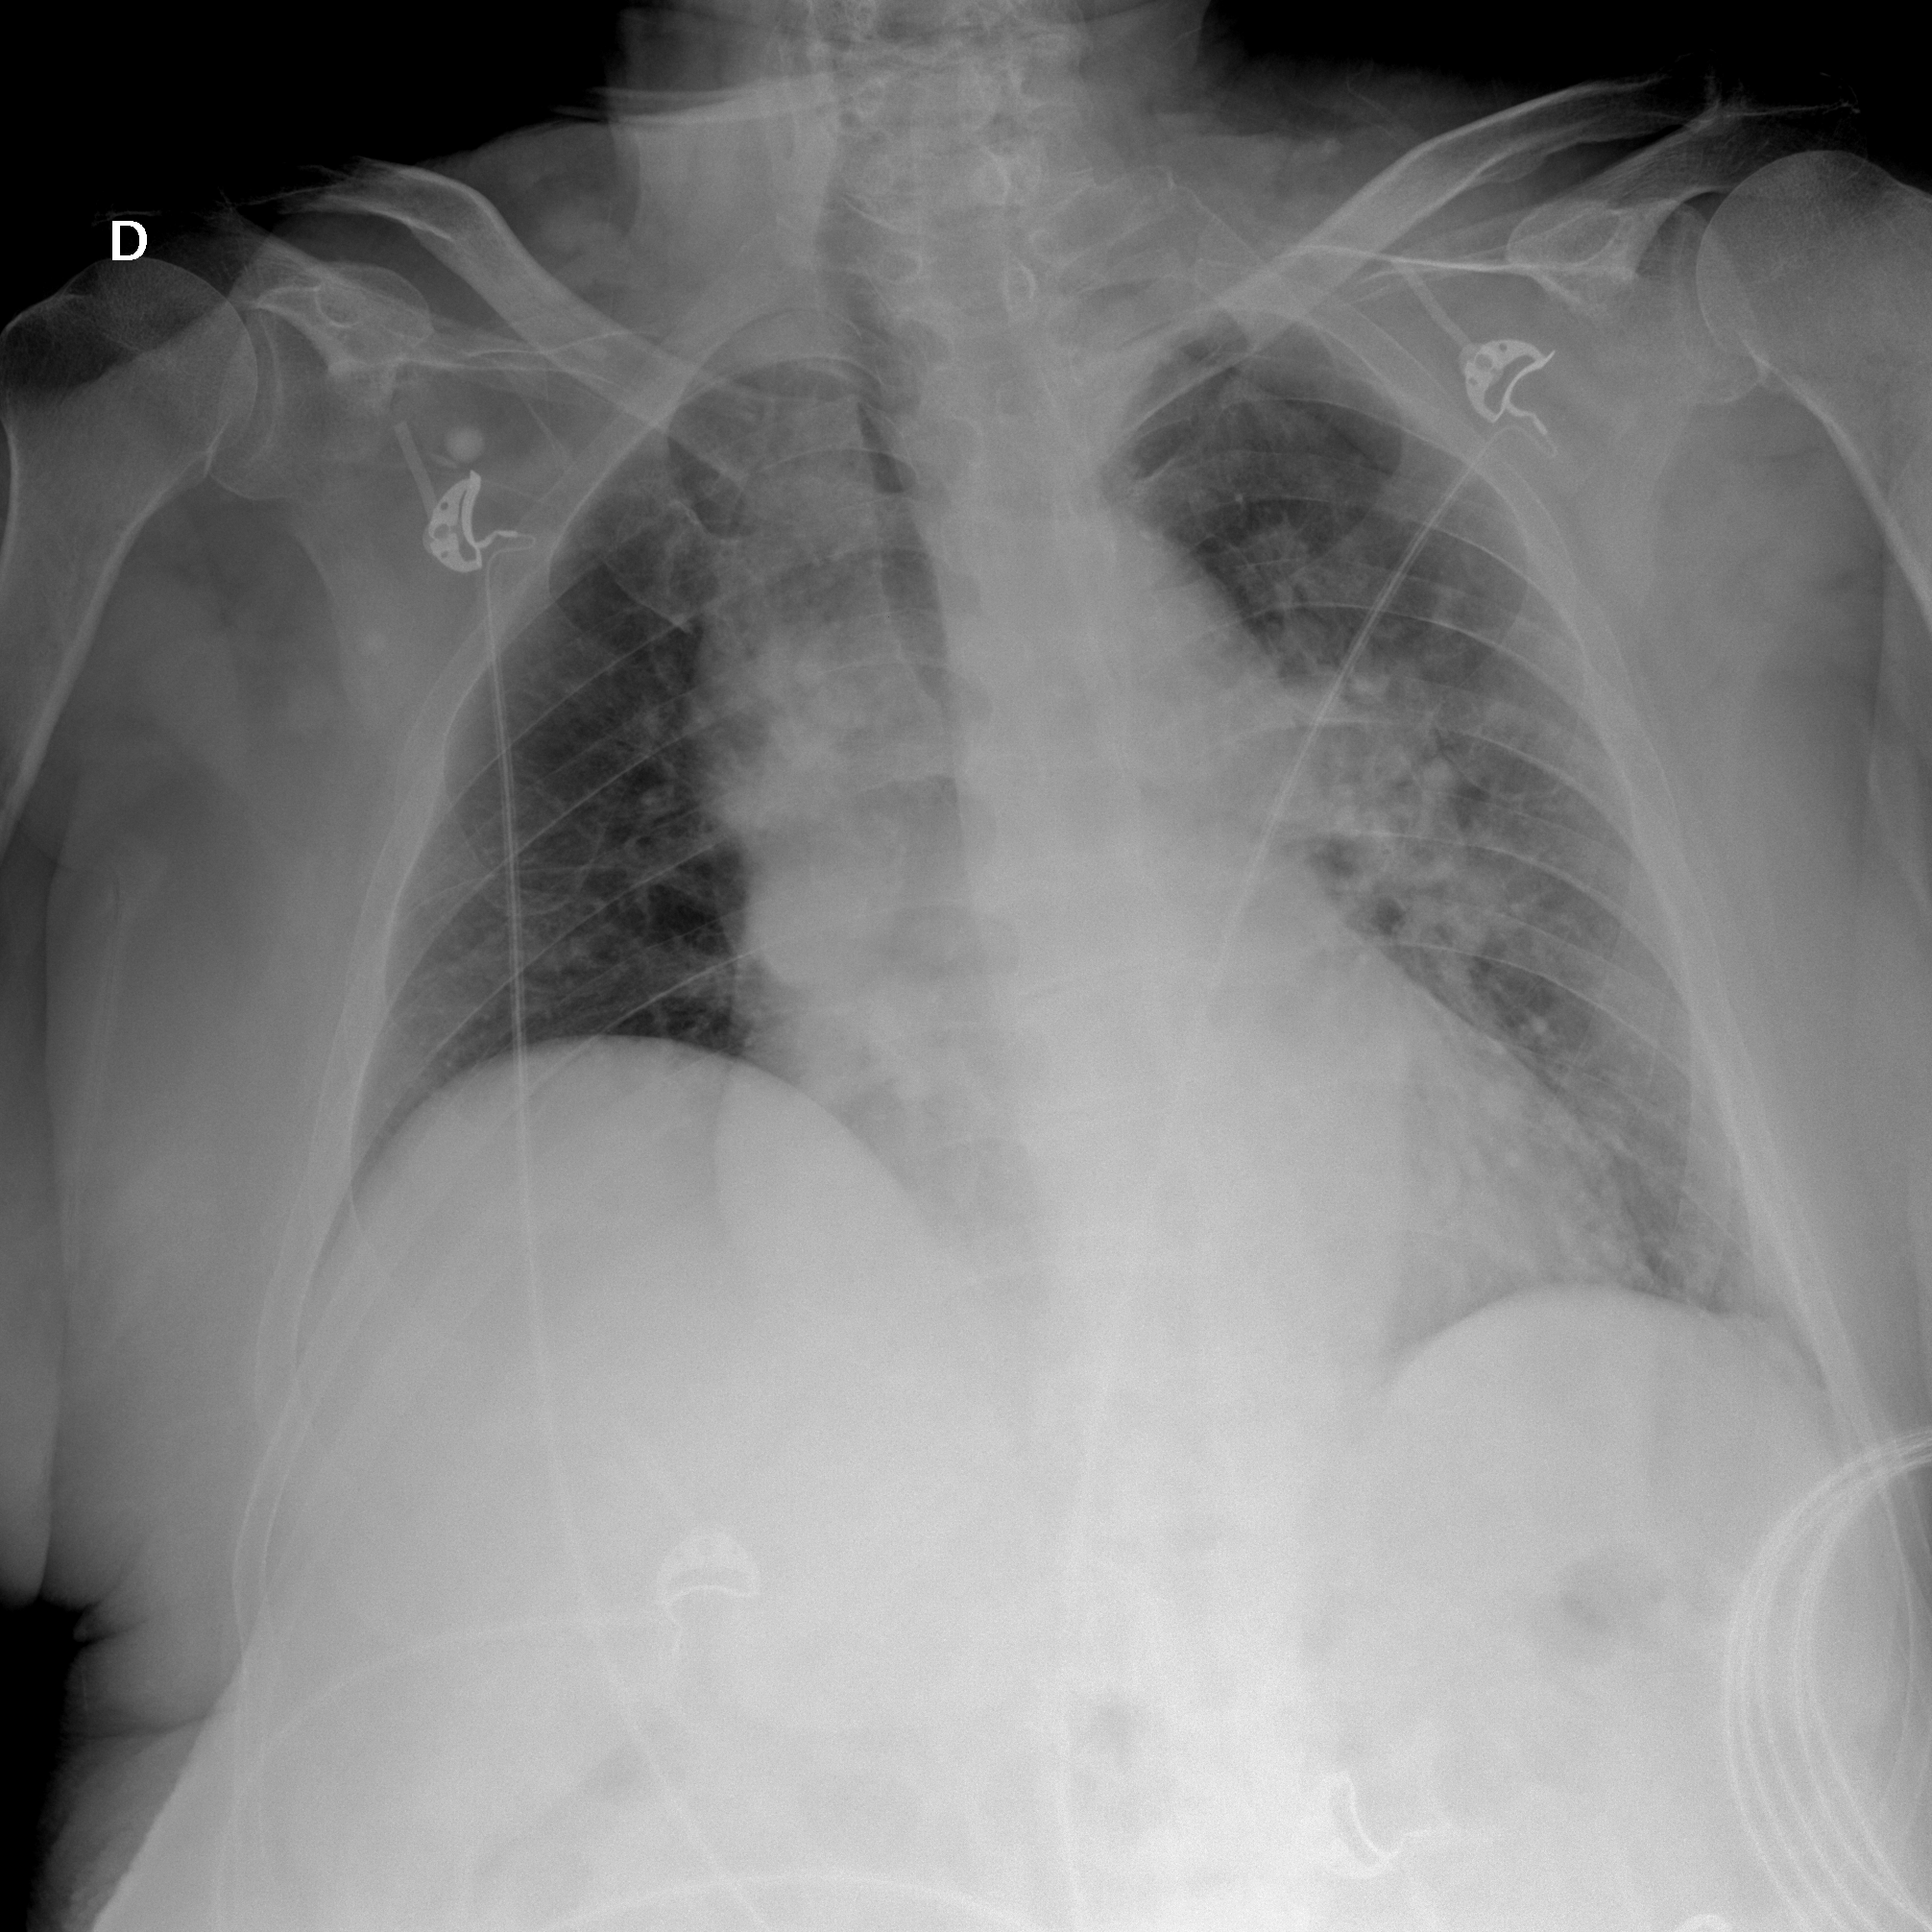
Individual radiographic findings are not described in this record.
Plain film of the chest, anteroposterior (AP) view.
The patient tested negative for COVID-19 on a nasopharyngeal swab.
An abnormal finding was recorded.